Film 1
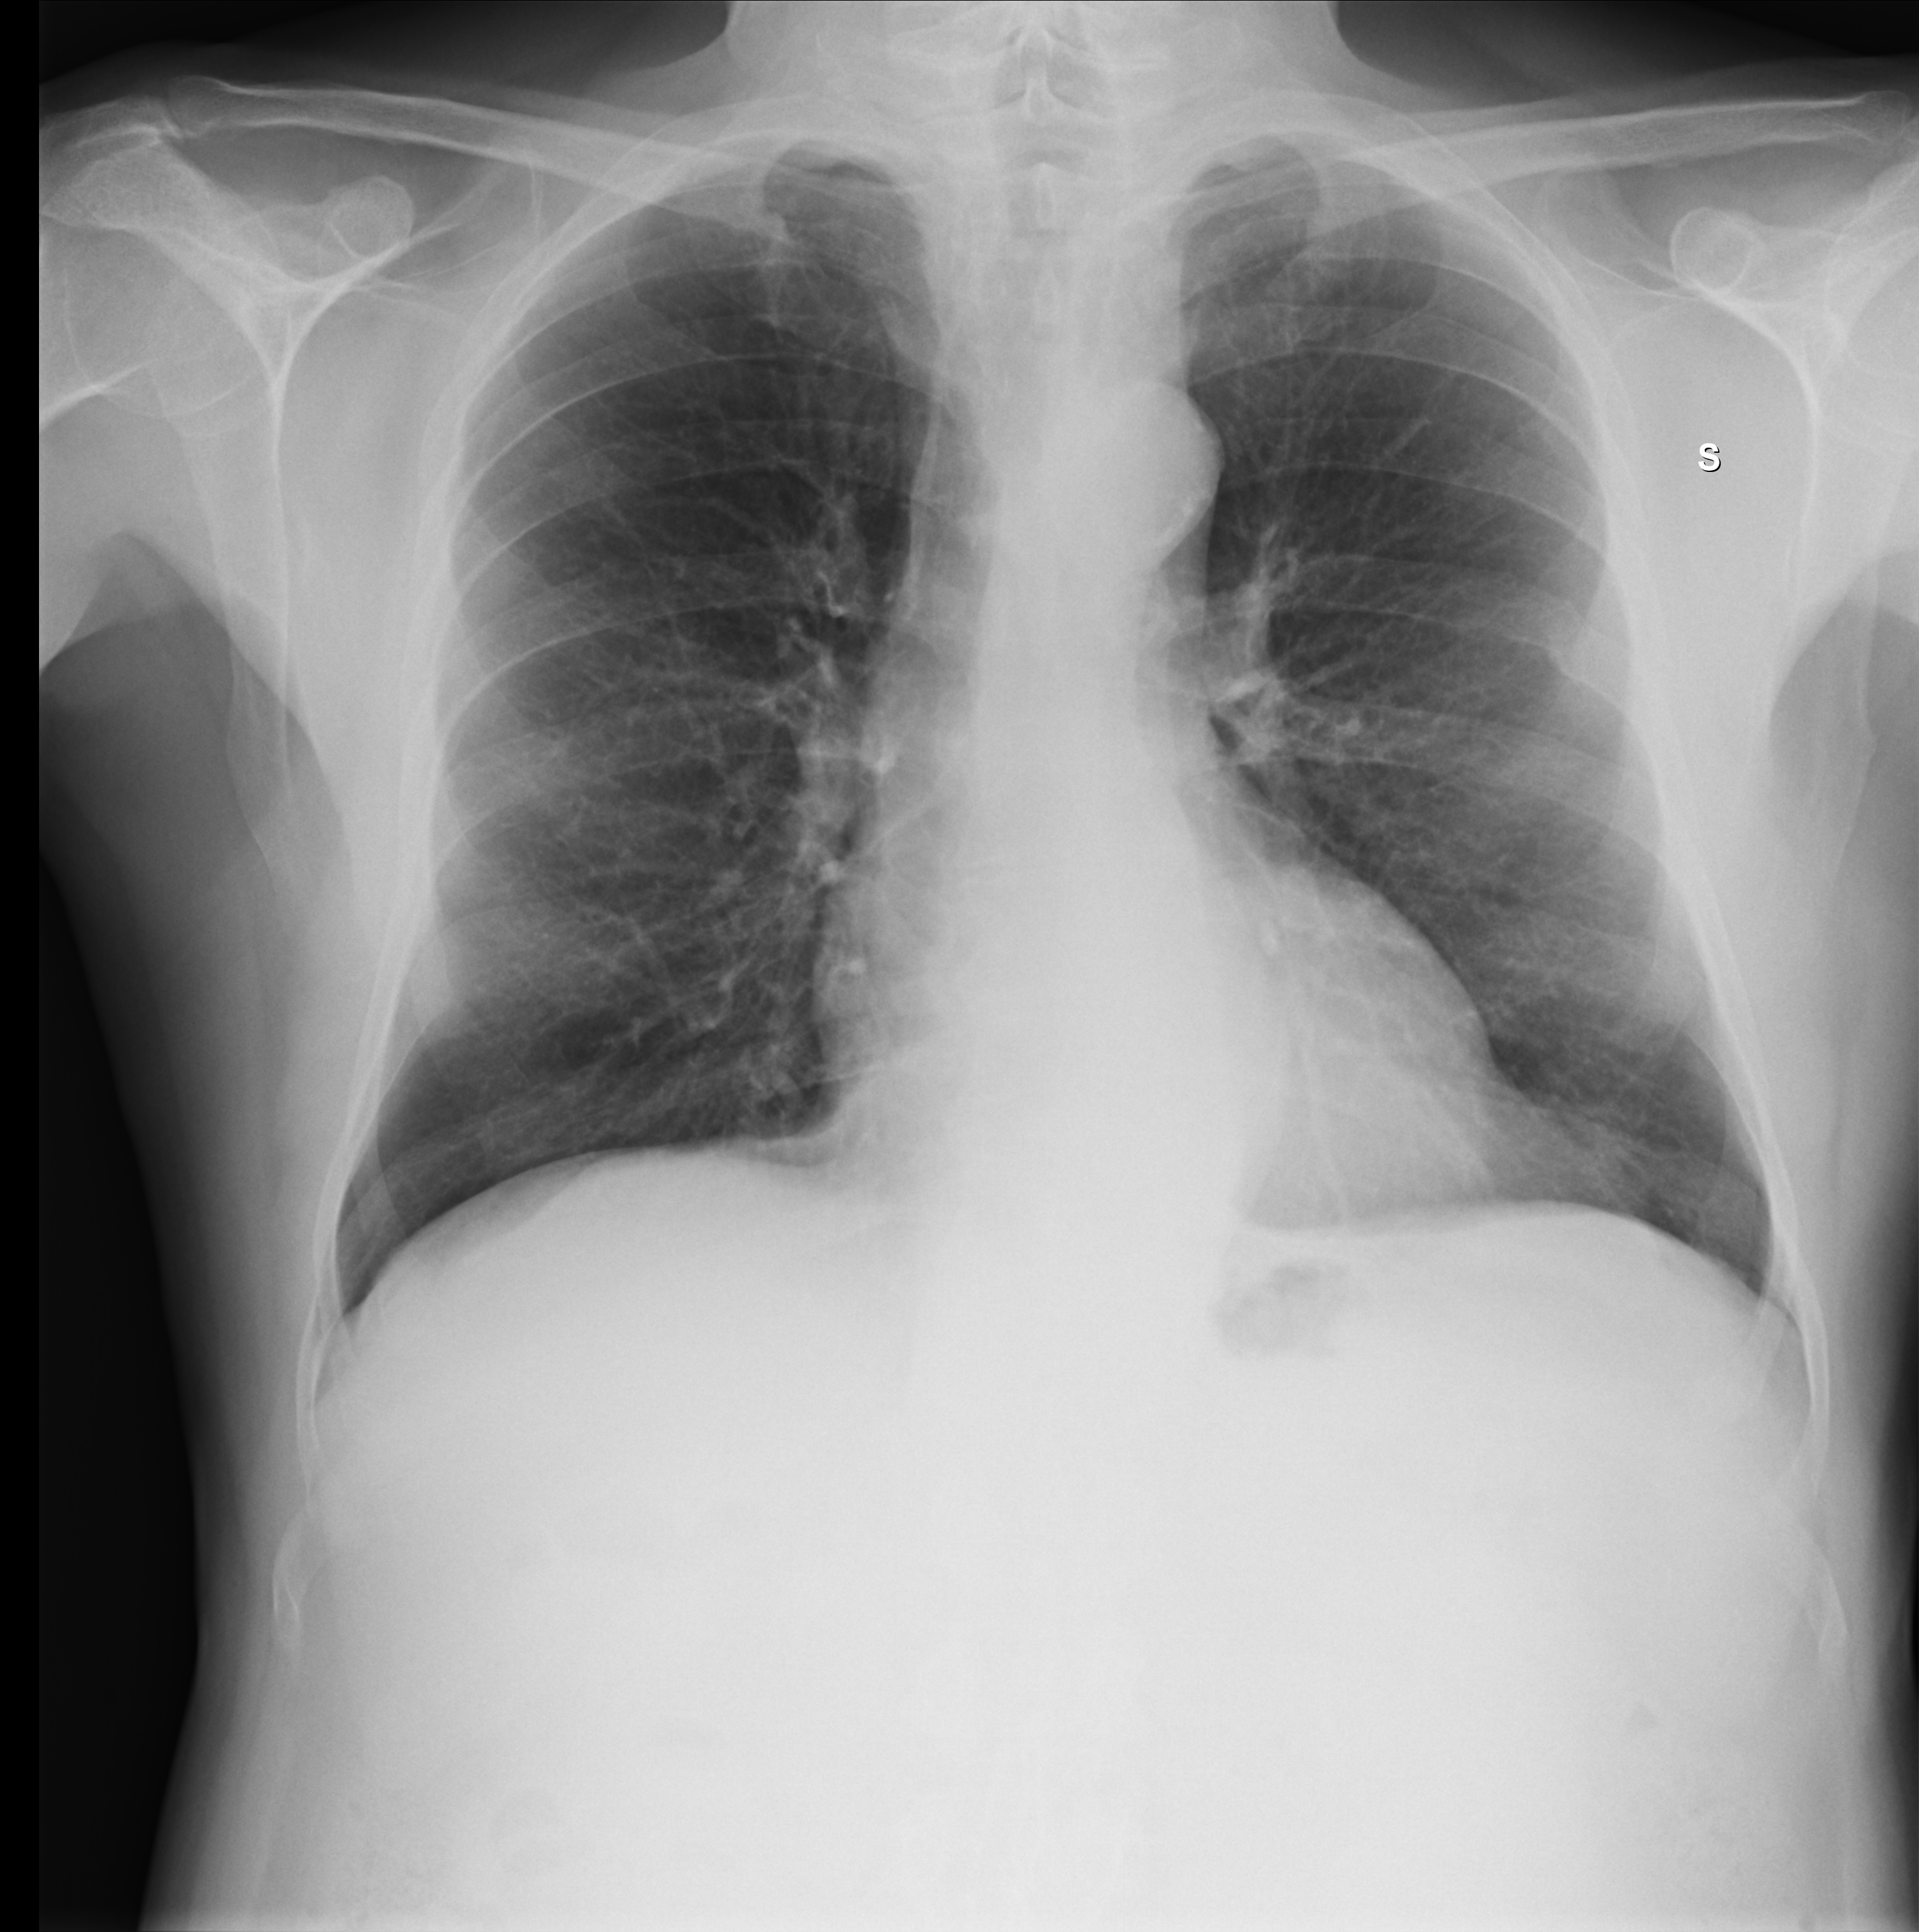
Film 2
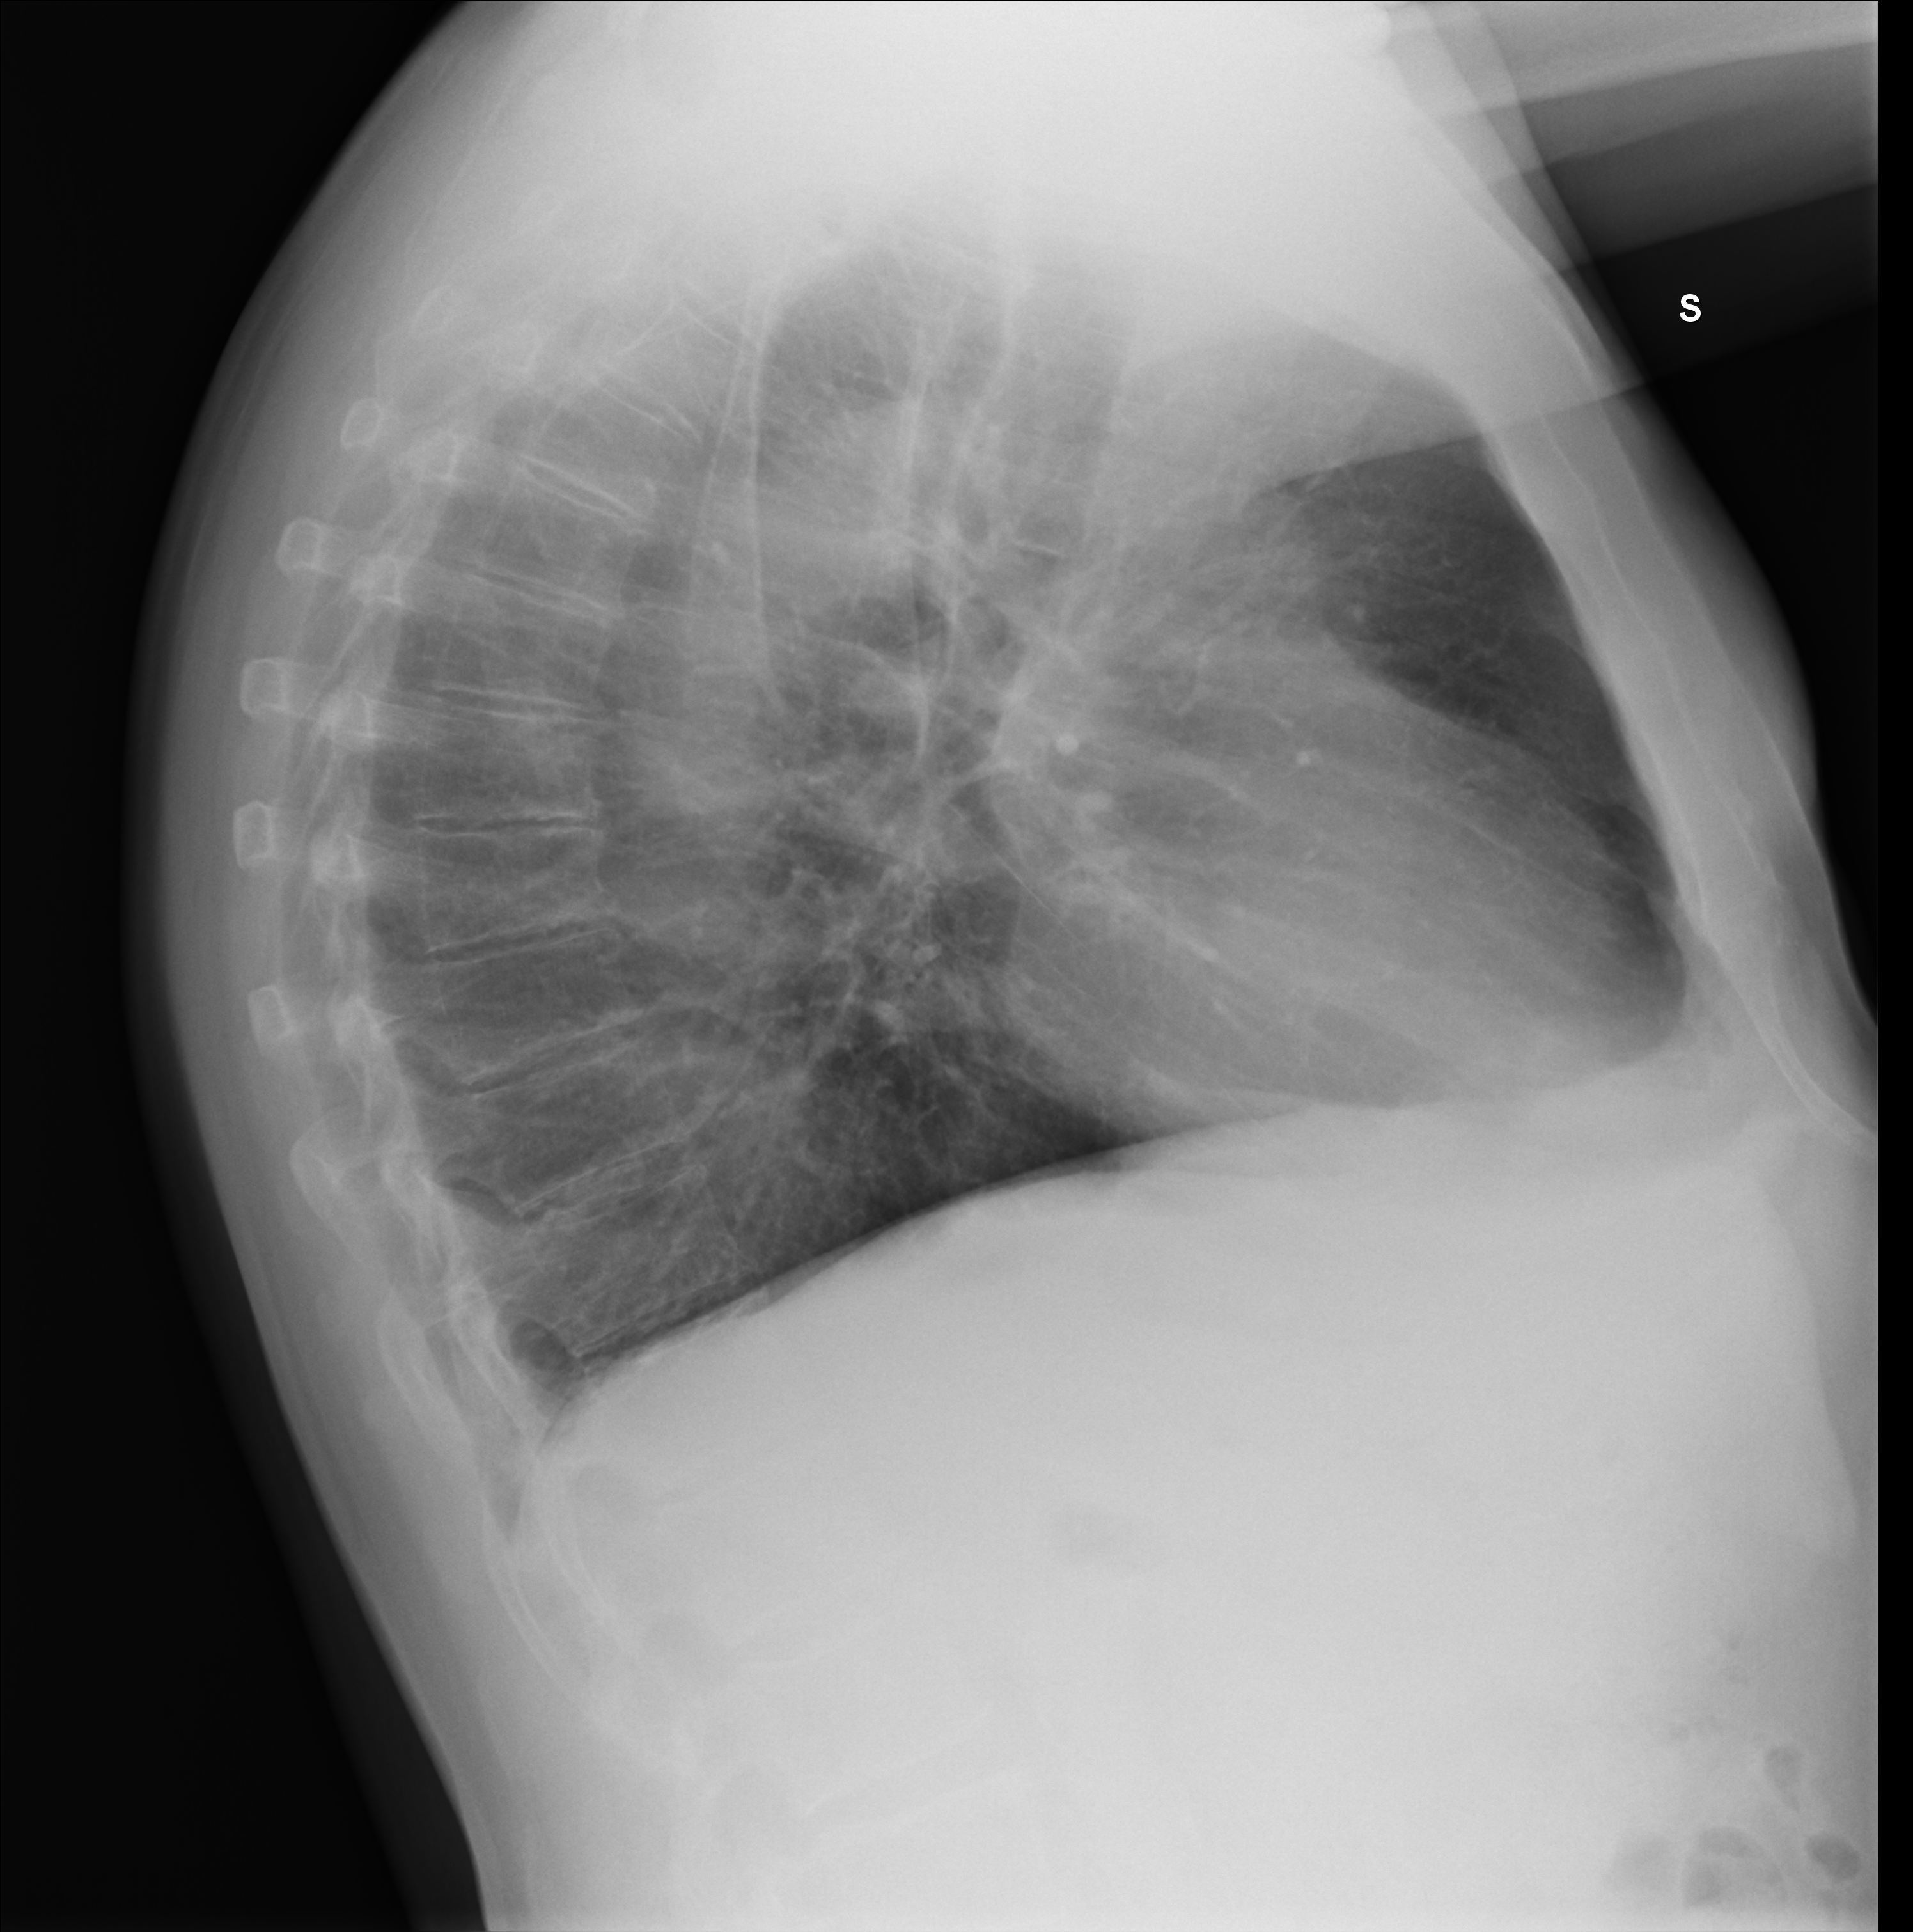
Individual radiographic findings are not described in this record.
Two chest films of the same patient: PA (Film 1), lateral (Film 2).
A nasopharyngeal swab did not detect SARS-CoV-2 in this patient.
A radiological abnormality was recorded.